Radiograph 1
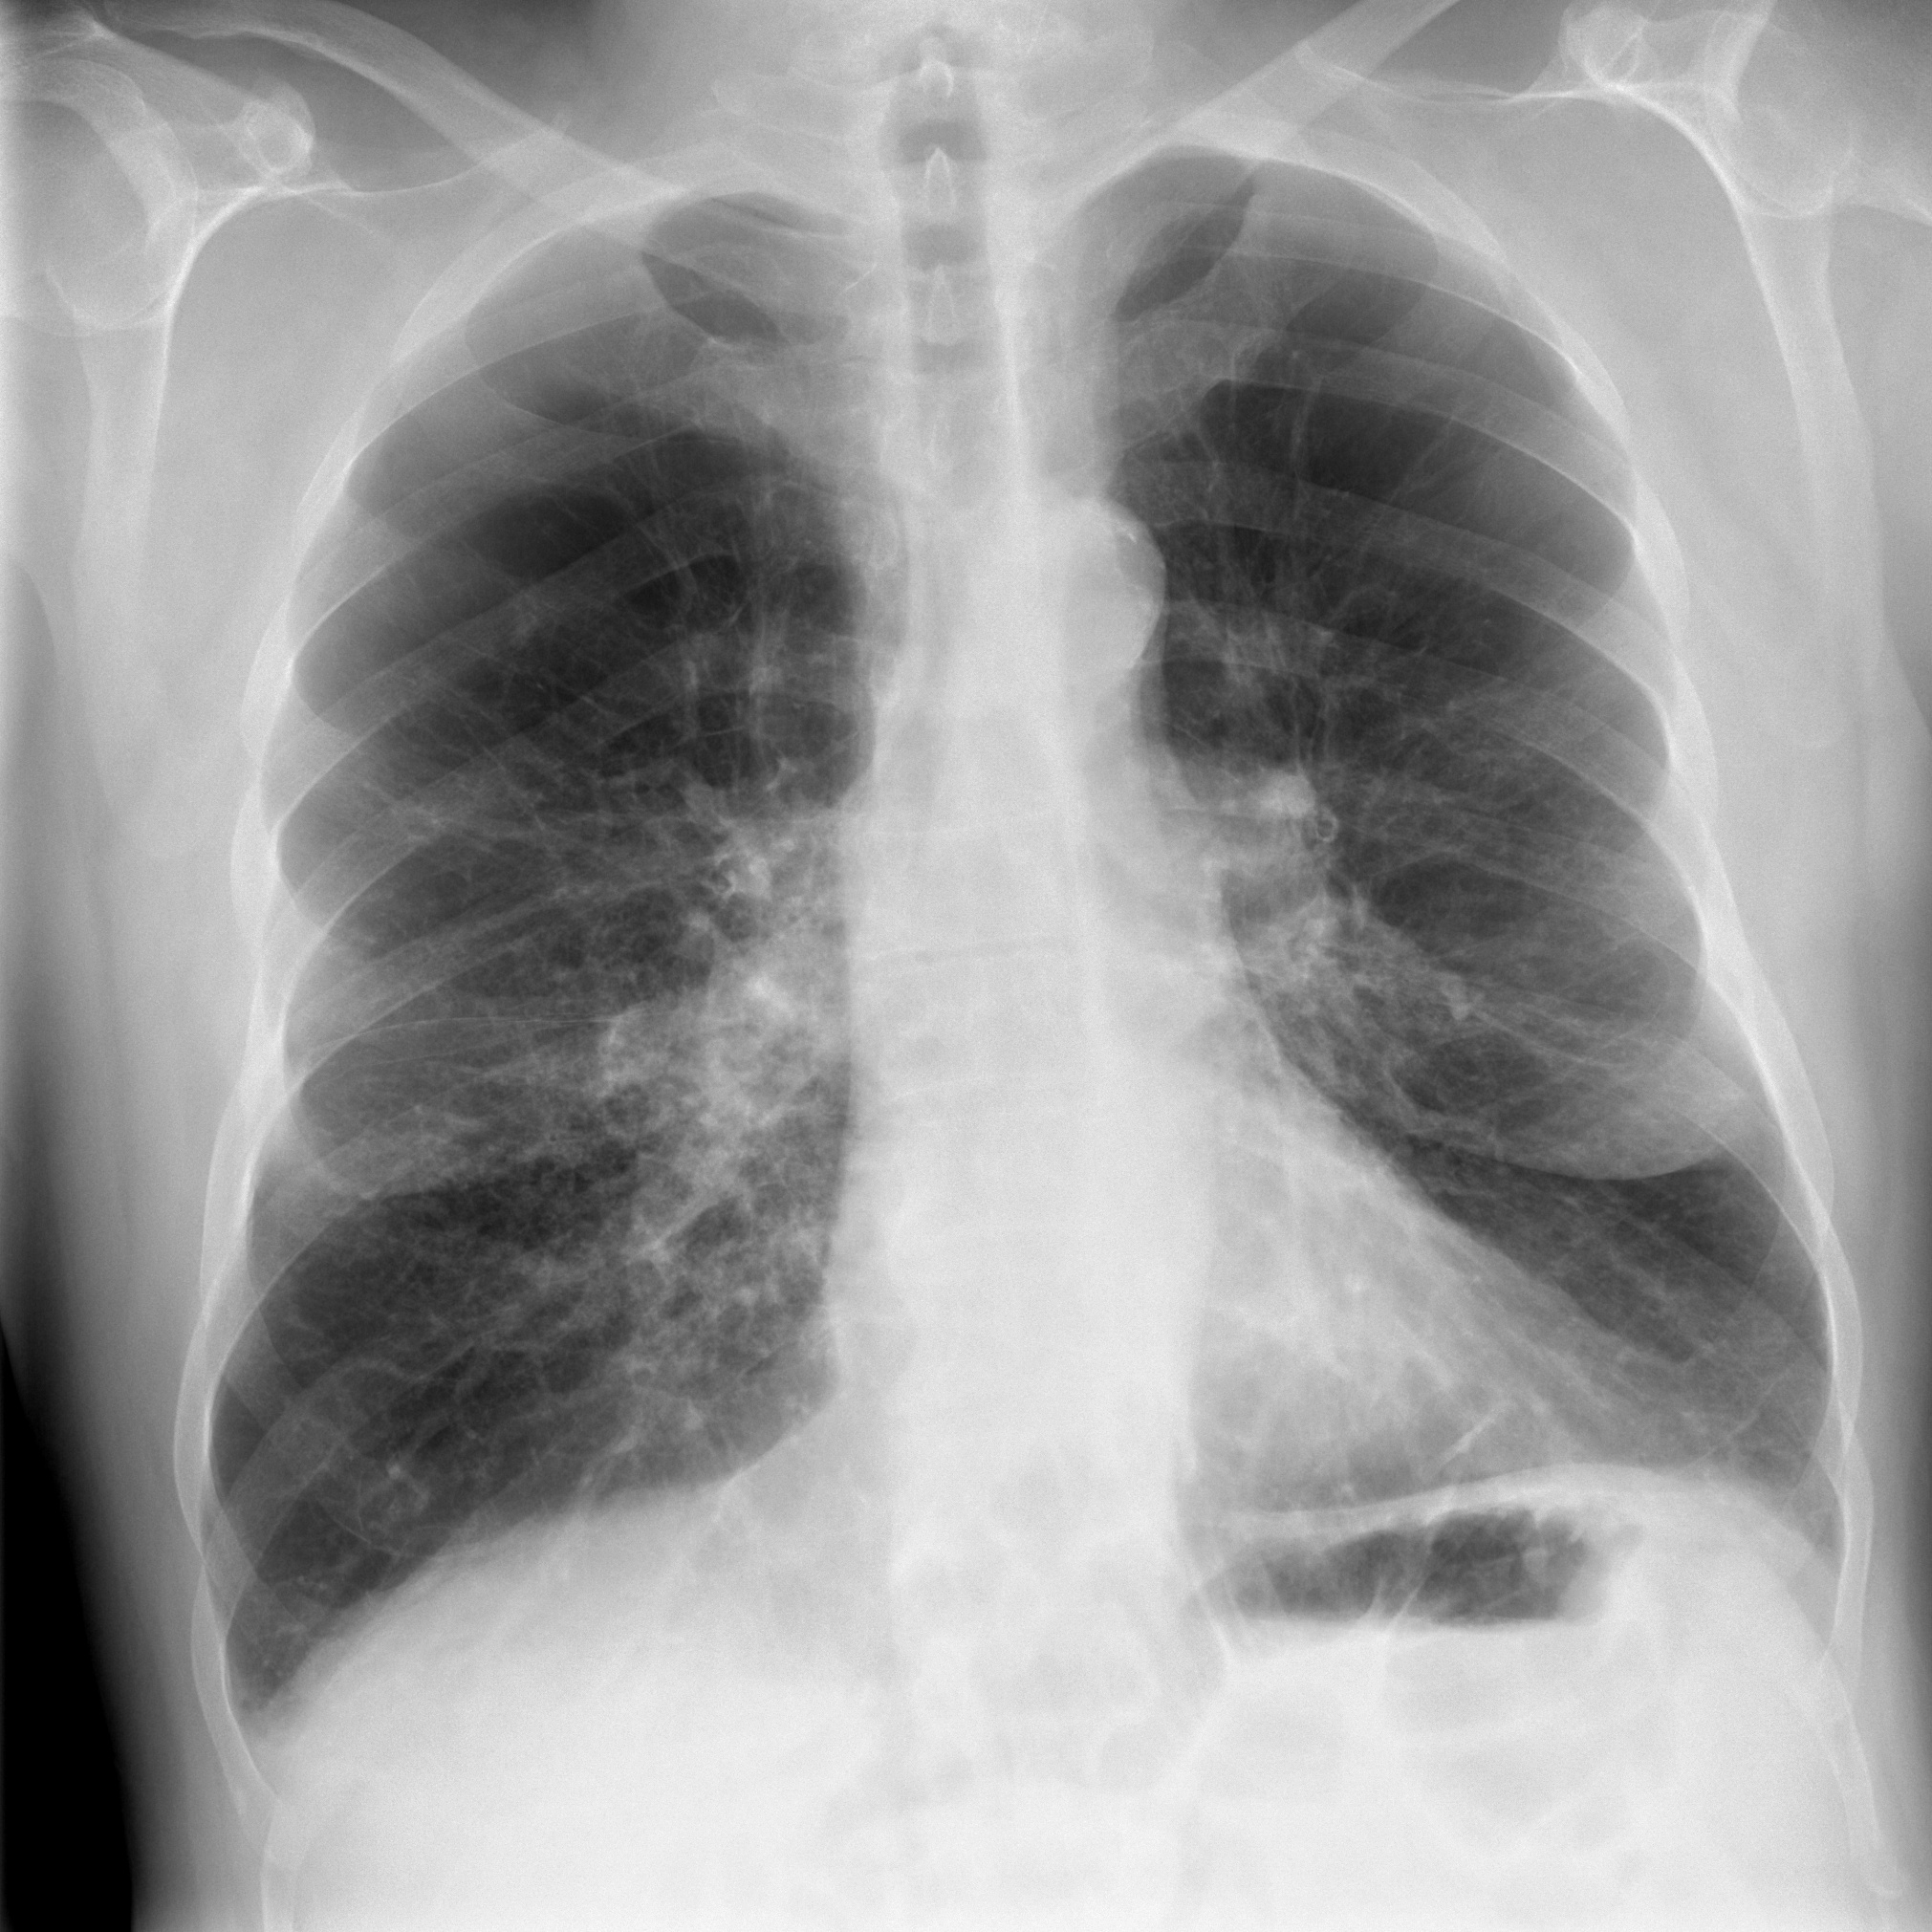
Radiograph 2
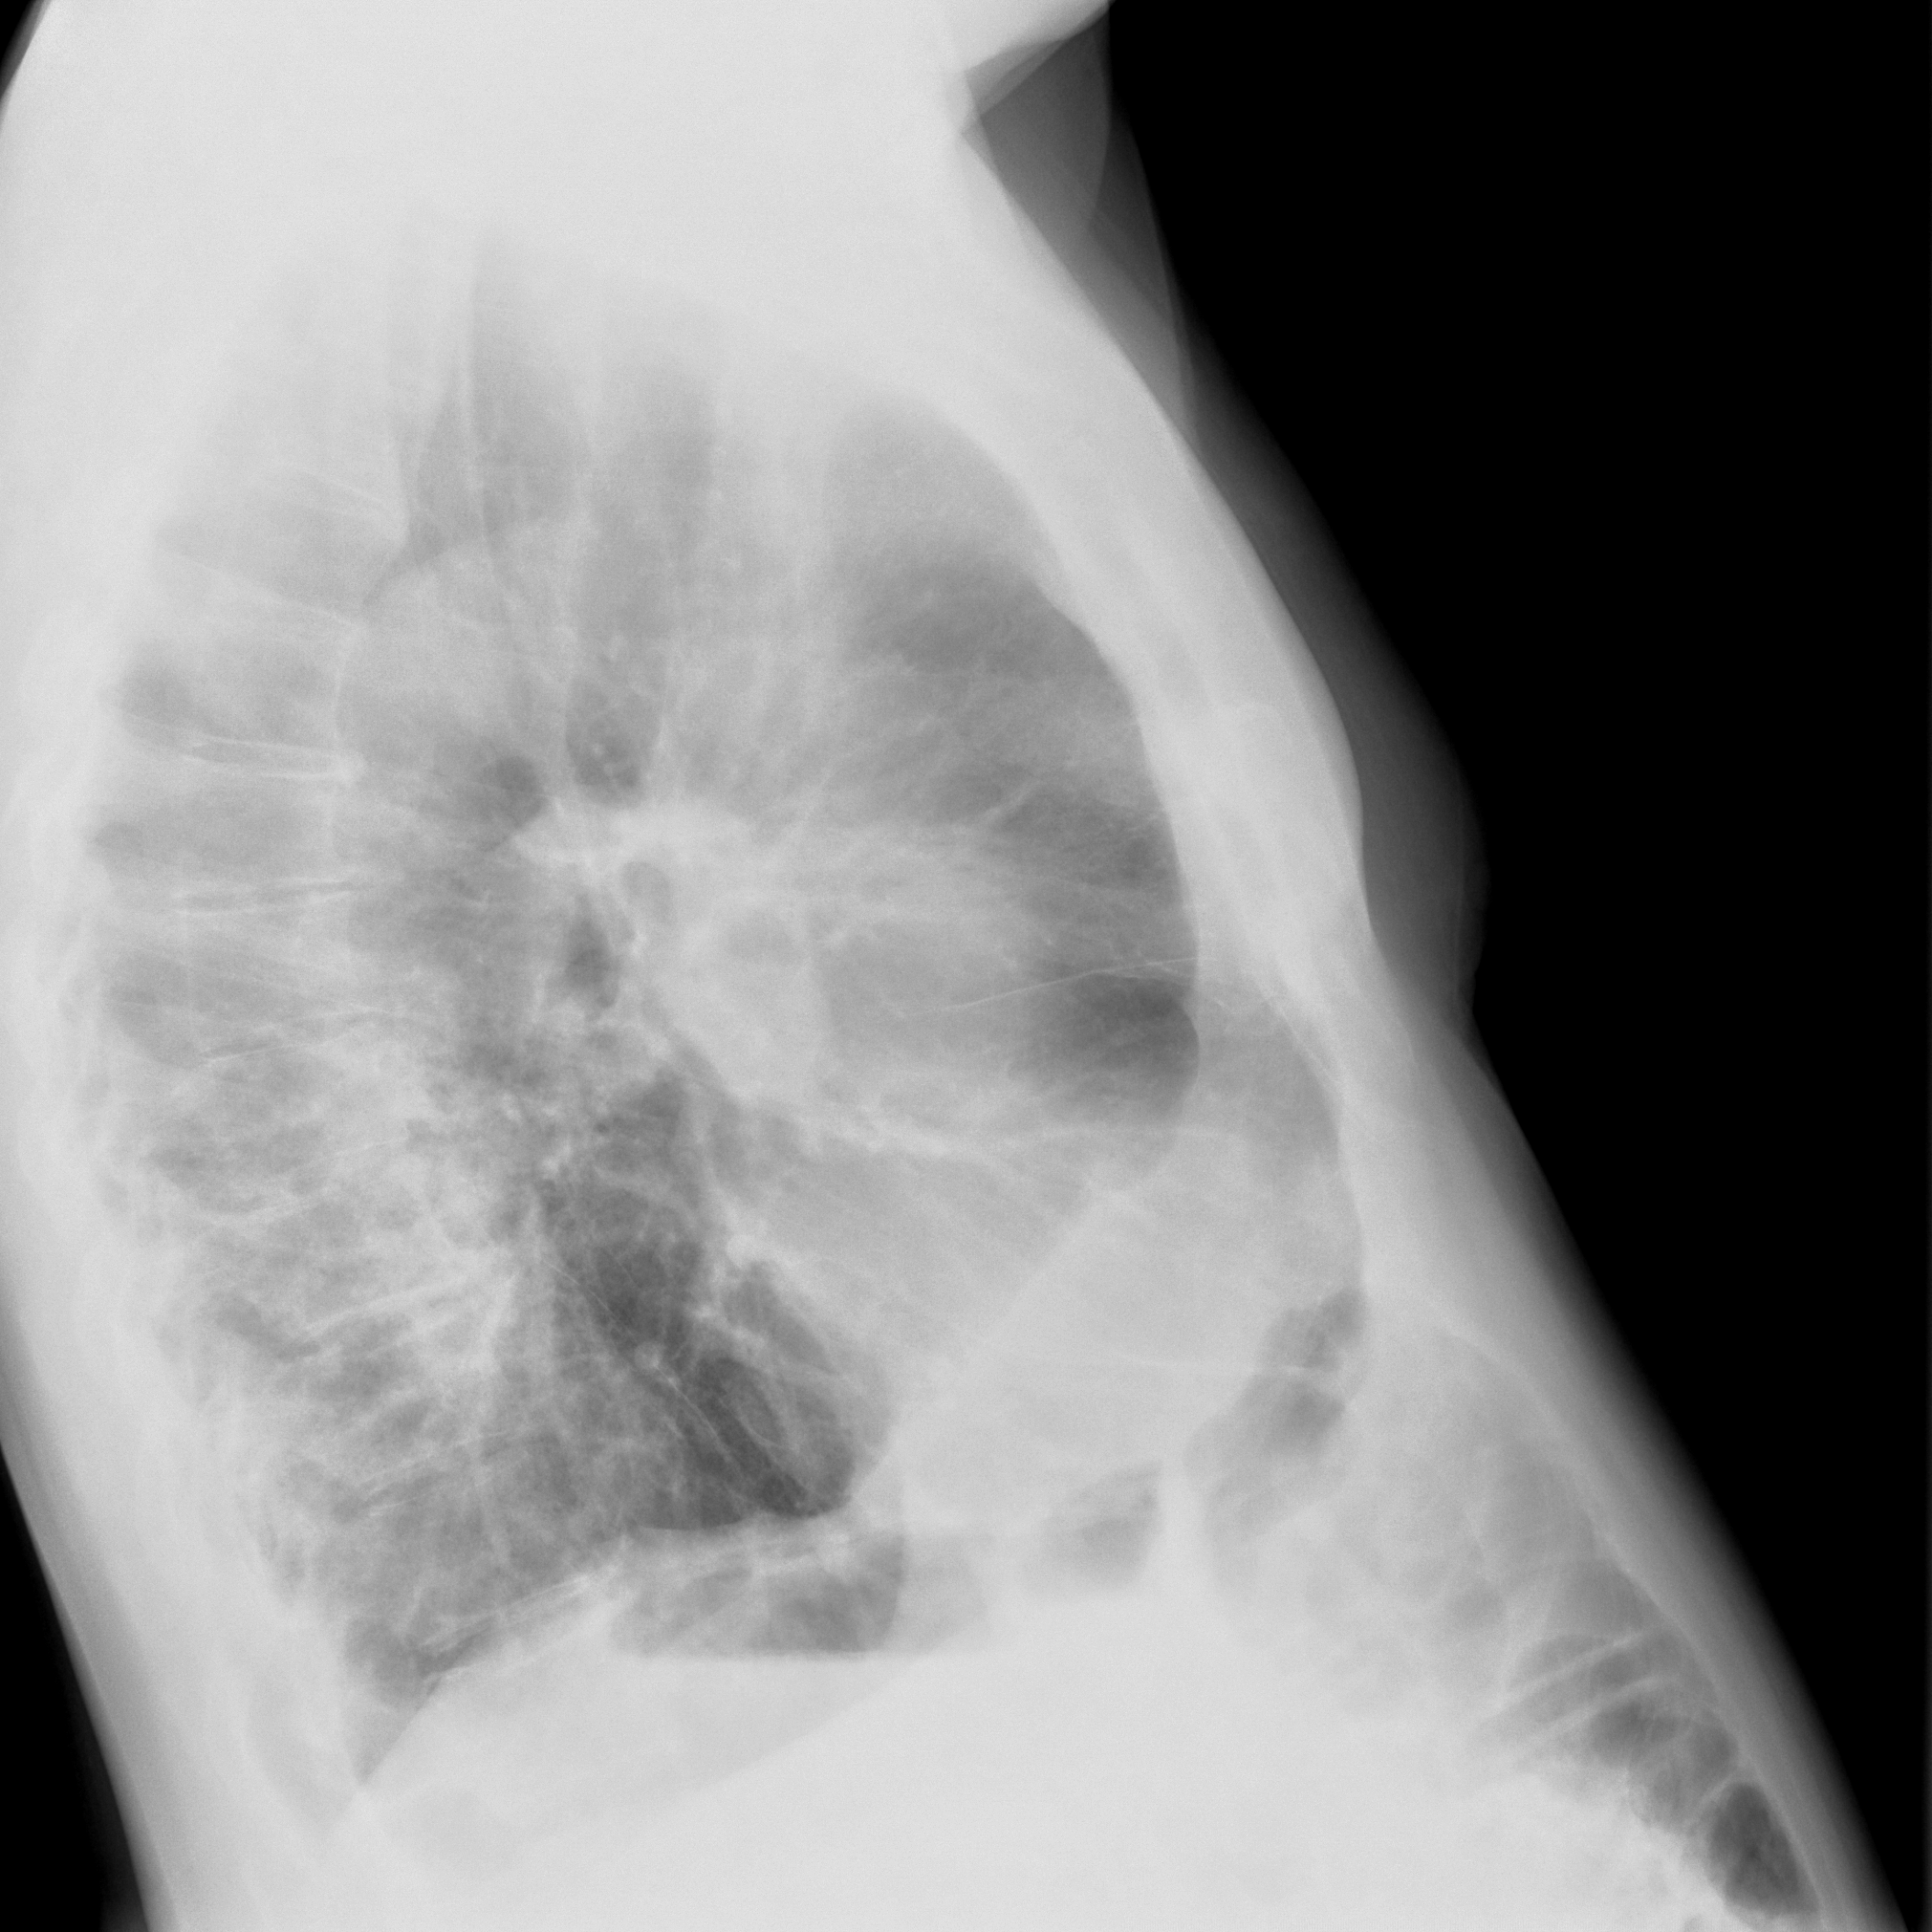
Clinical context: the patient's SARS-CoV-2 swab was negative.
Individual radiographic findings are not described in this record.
Examination: chest radiograph
Projection: PA (Radiograph 1)
Recorded assessment: abnormal (finding recorded)